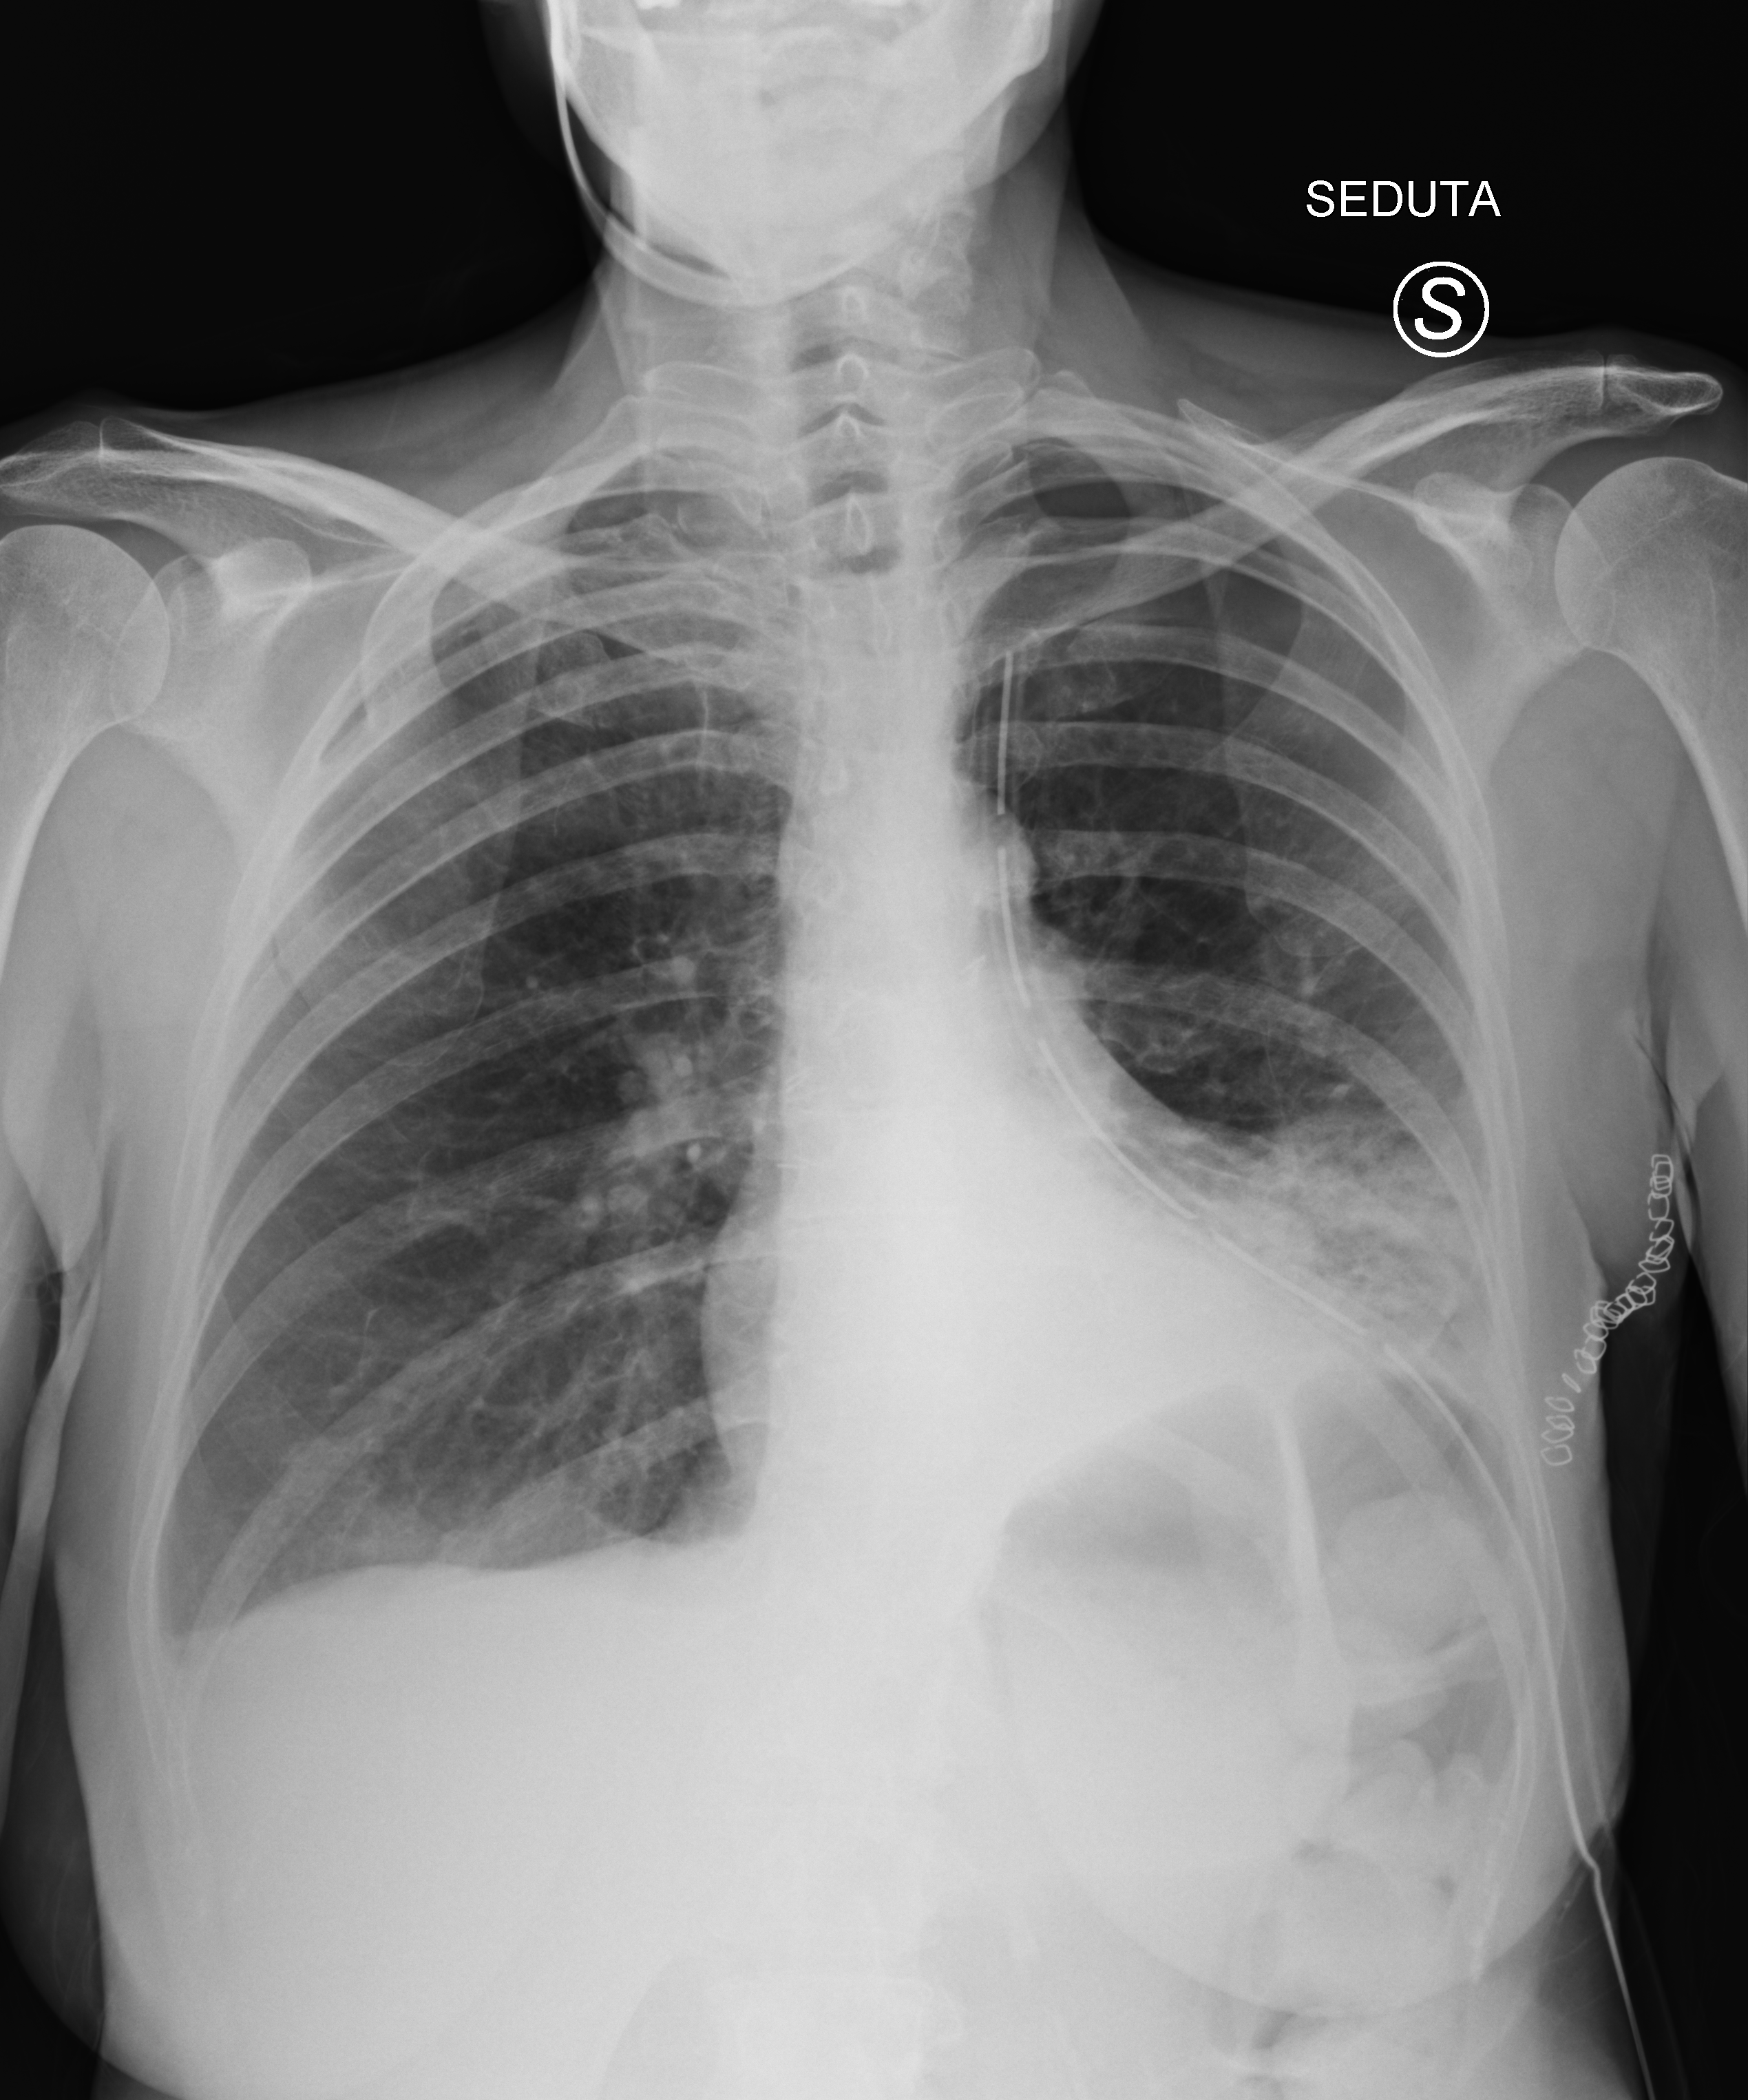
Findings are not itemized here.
Study: chest X-ray
View: AP
SARS-CoV-2 swab result: negative
Finding label: abnormal finding present